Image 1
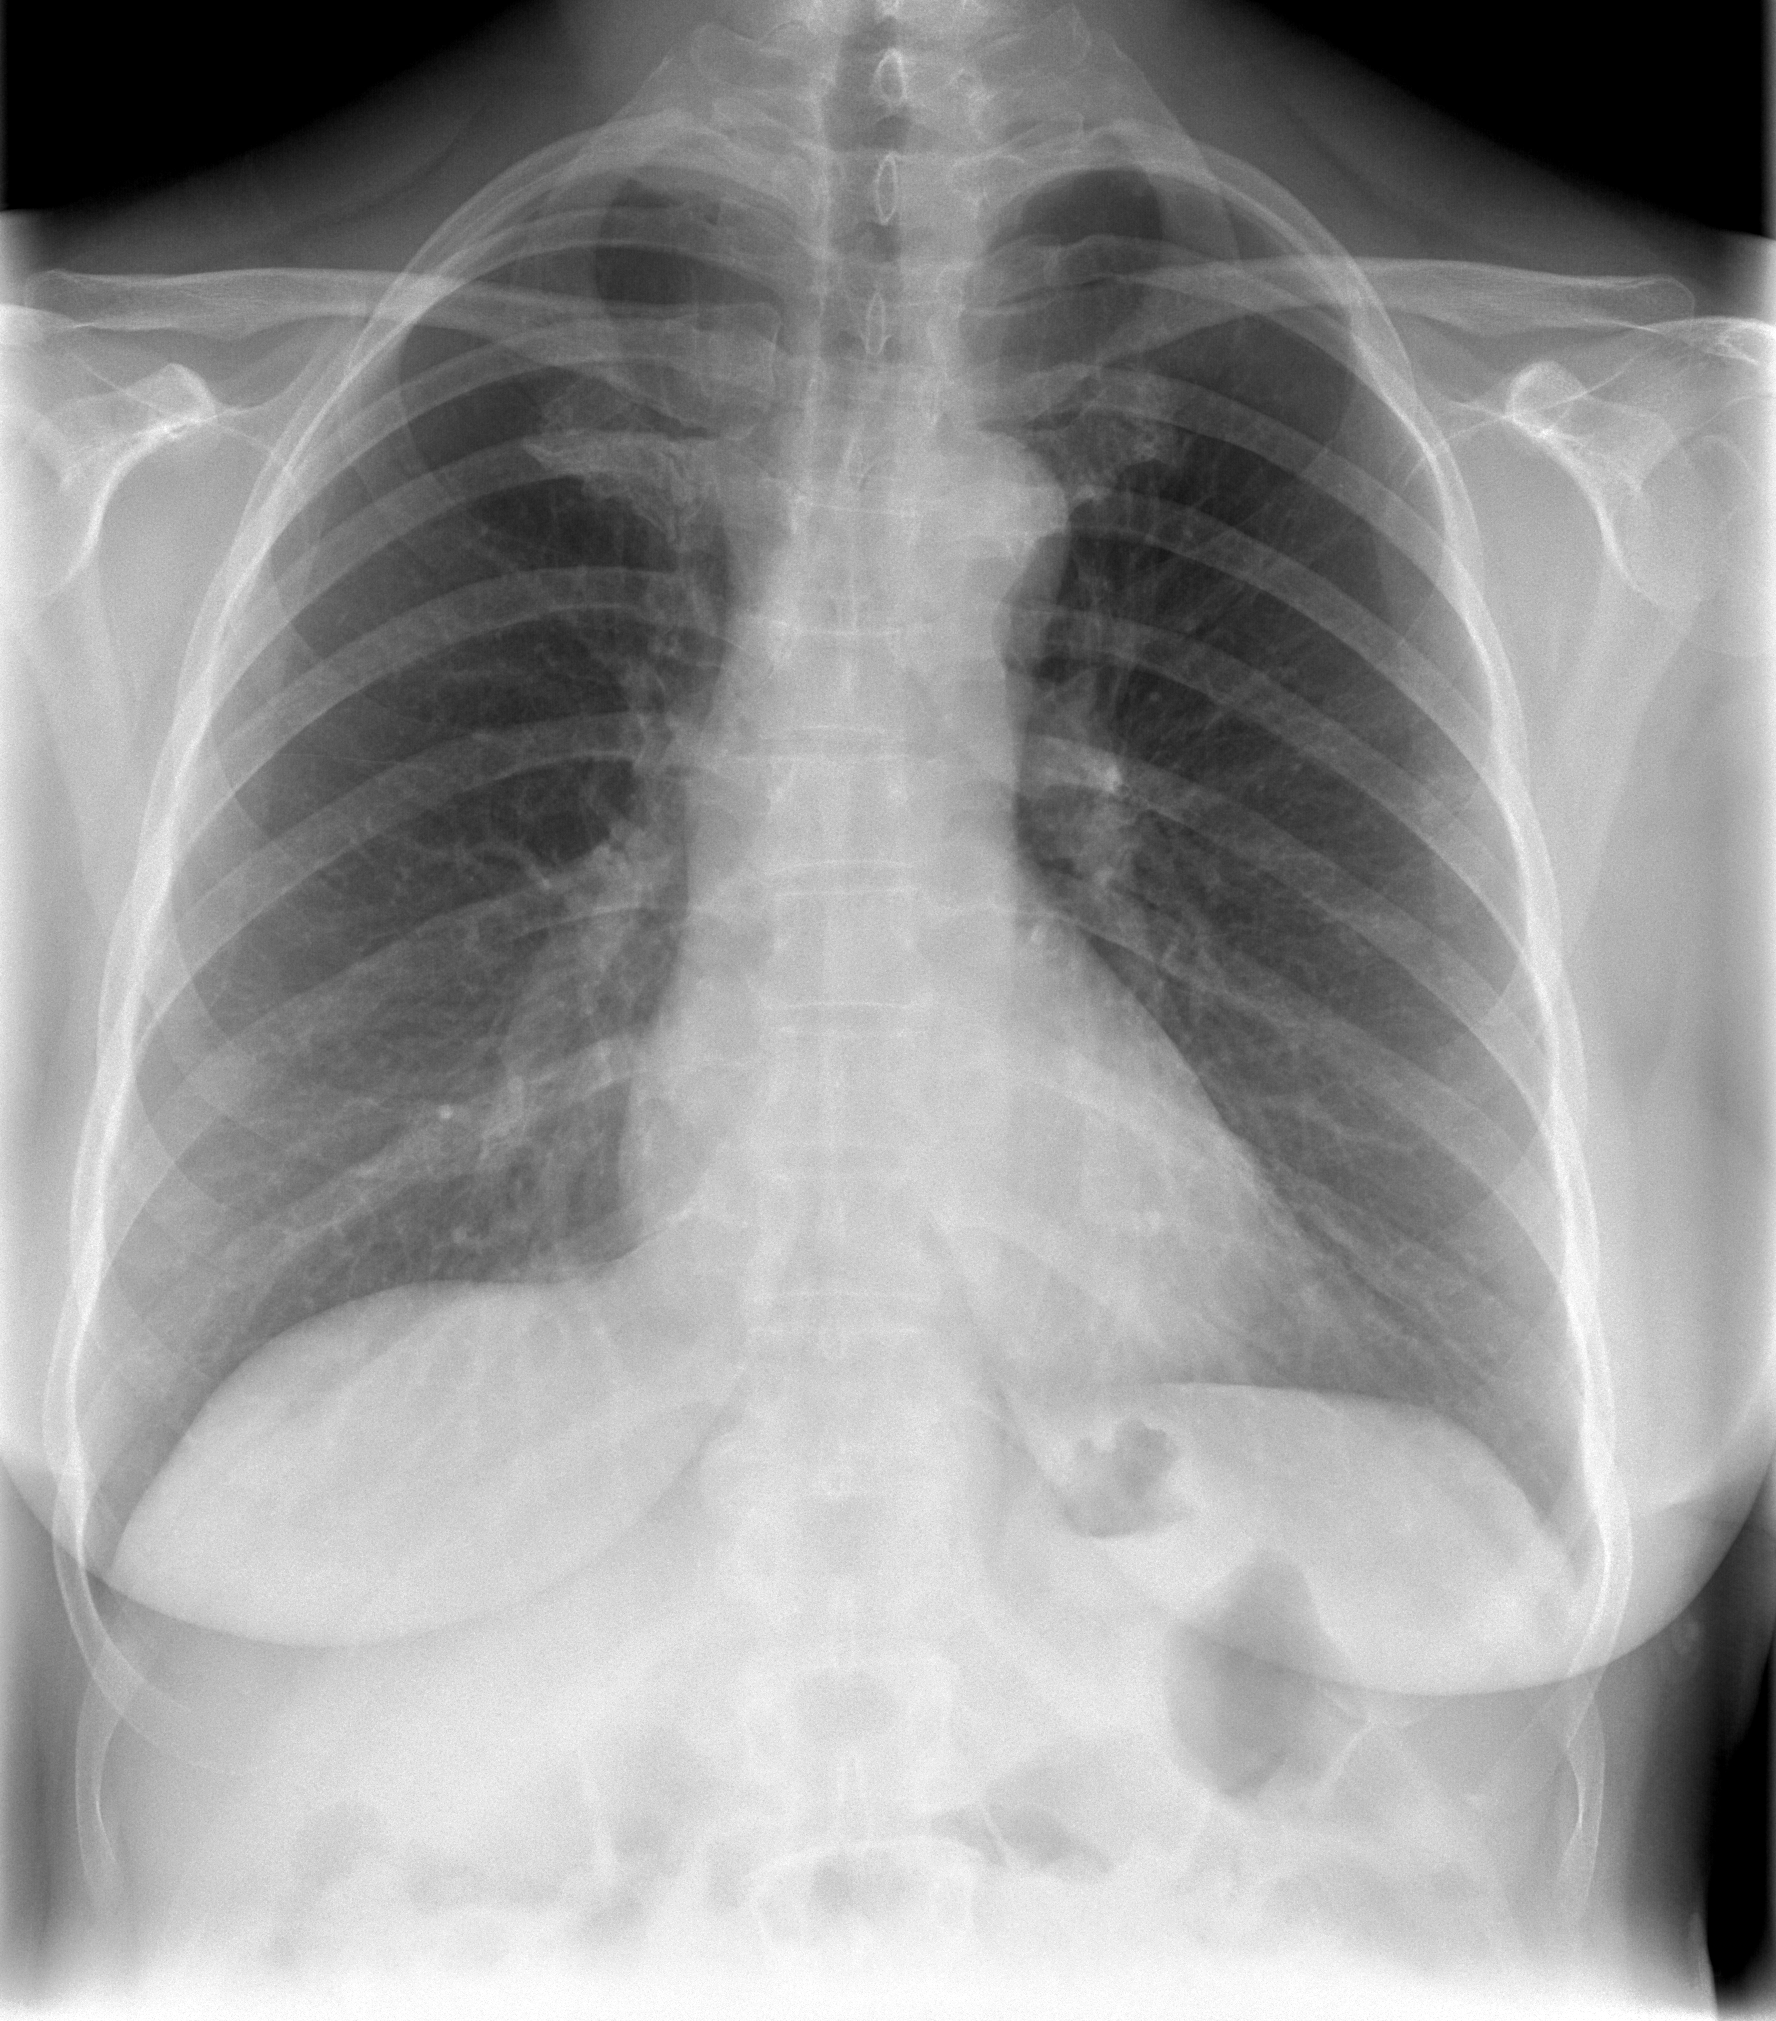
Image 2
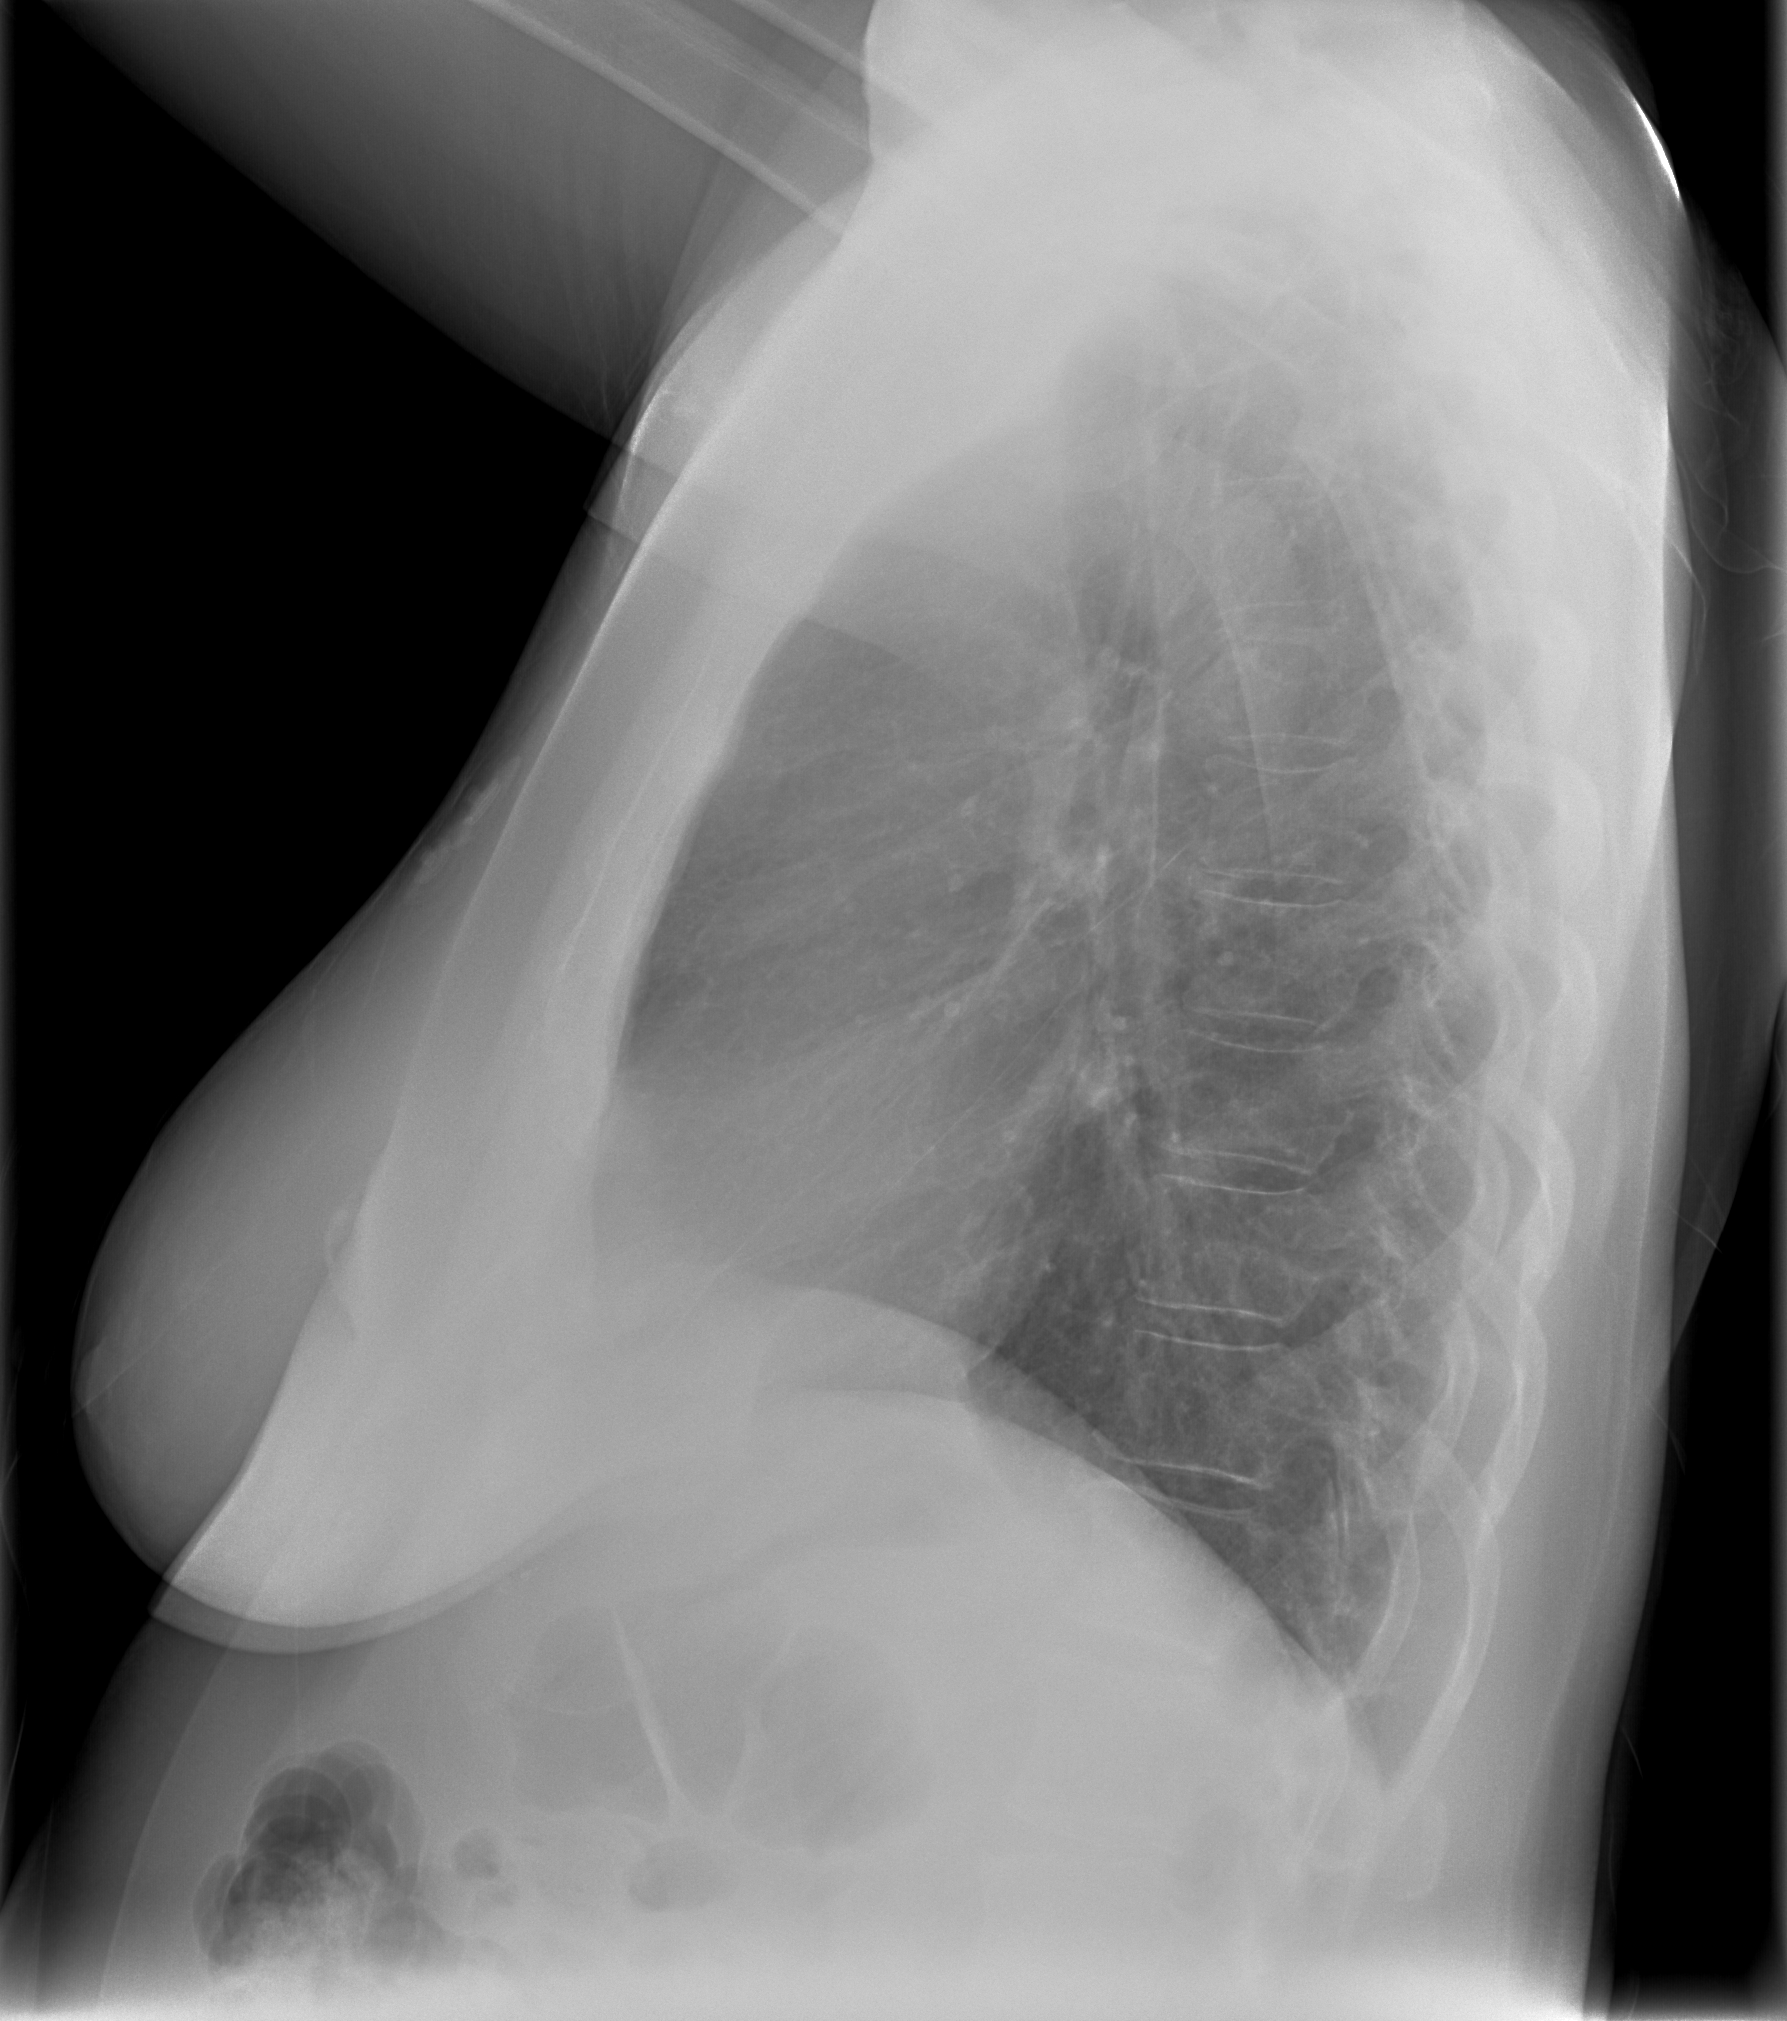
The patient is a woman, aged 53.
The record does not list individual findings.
Chest radiographs from one examination: PA (Image 1), lateral (Image 2).
The patient's COVID-19 swab test came back positive.
At least one radiological finding was recorded.